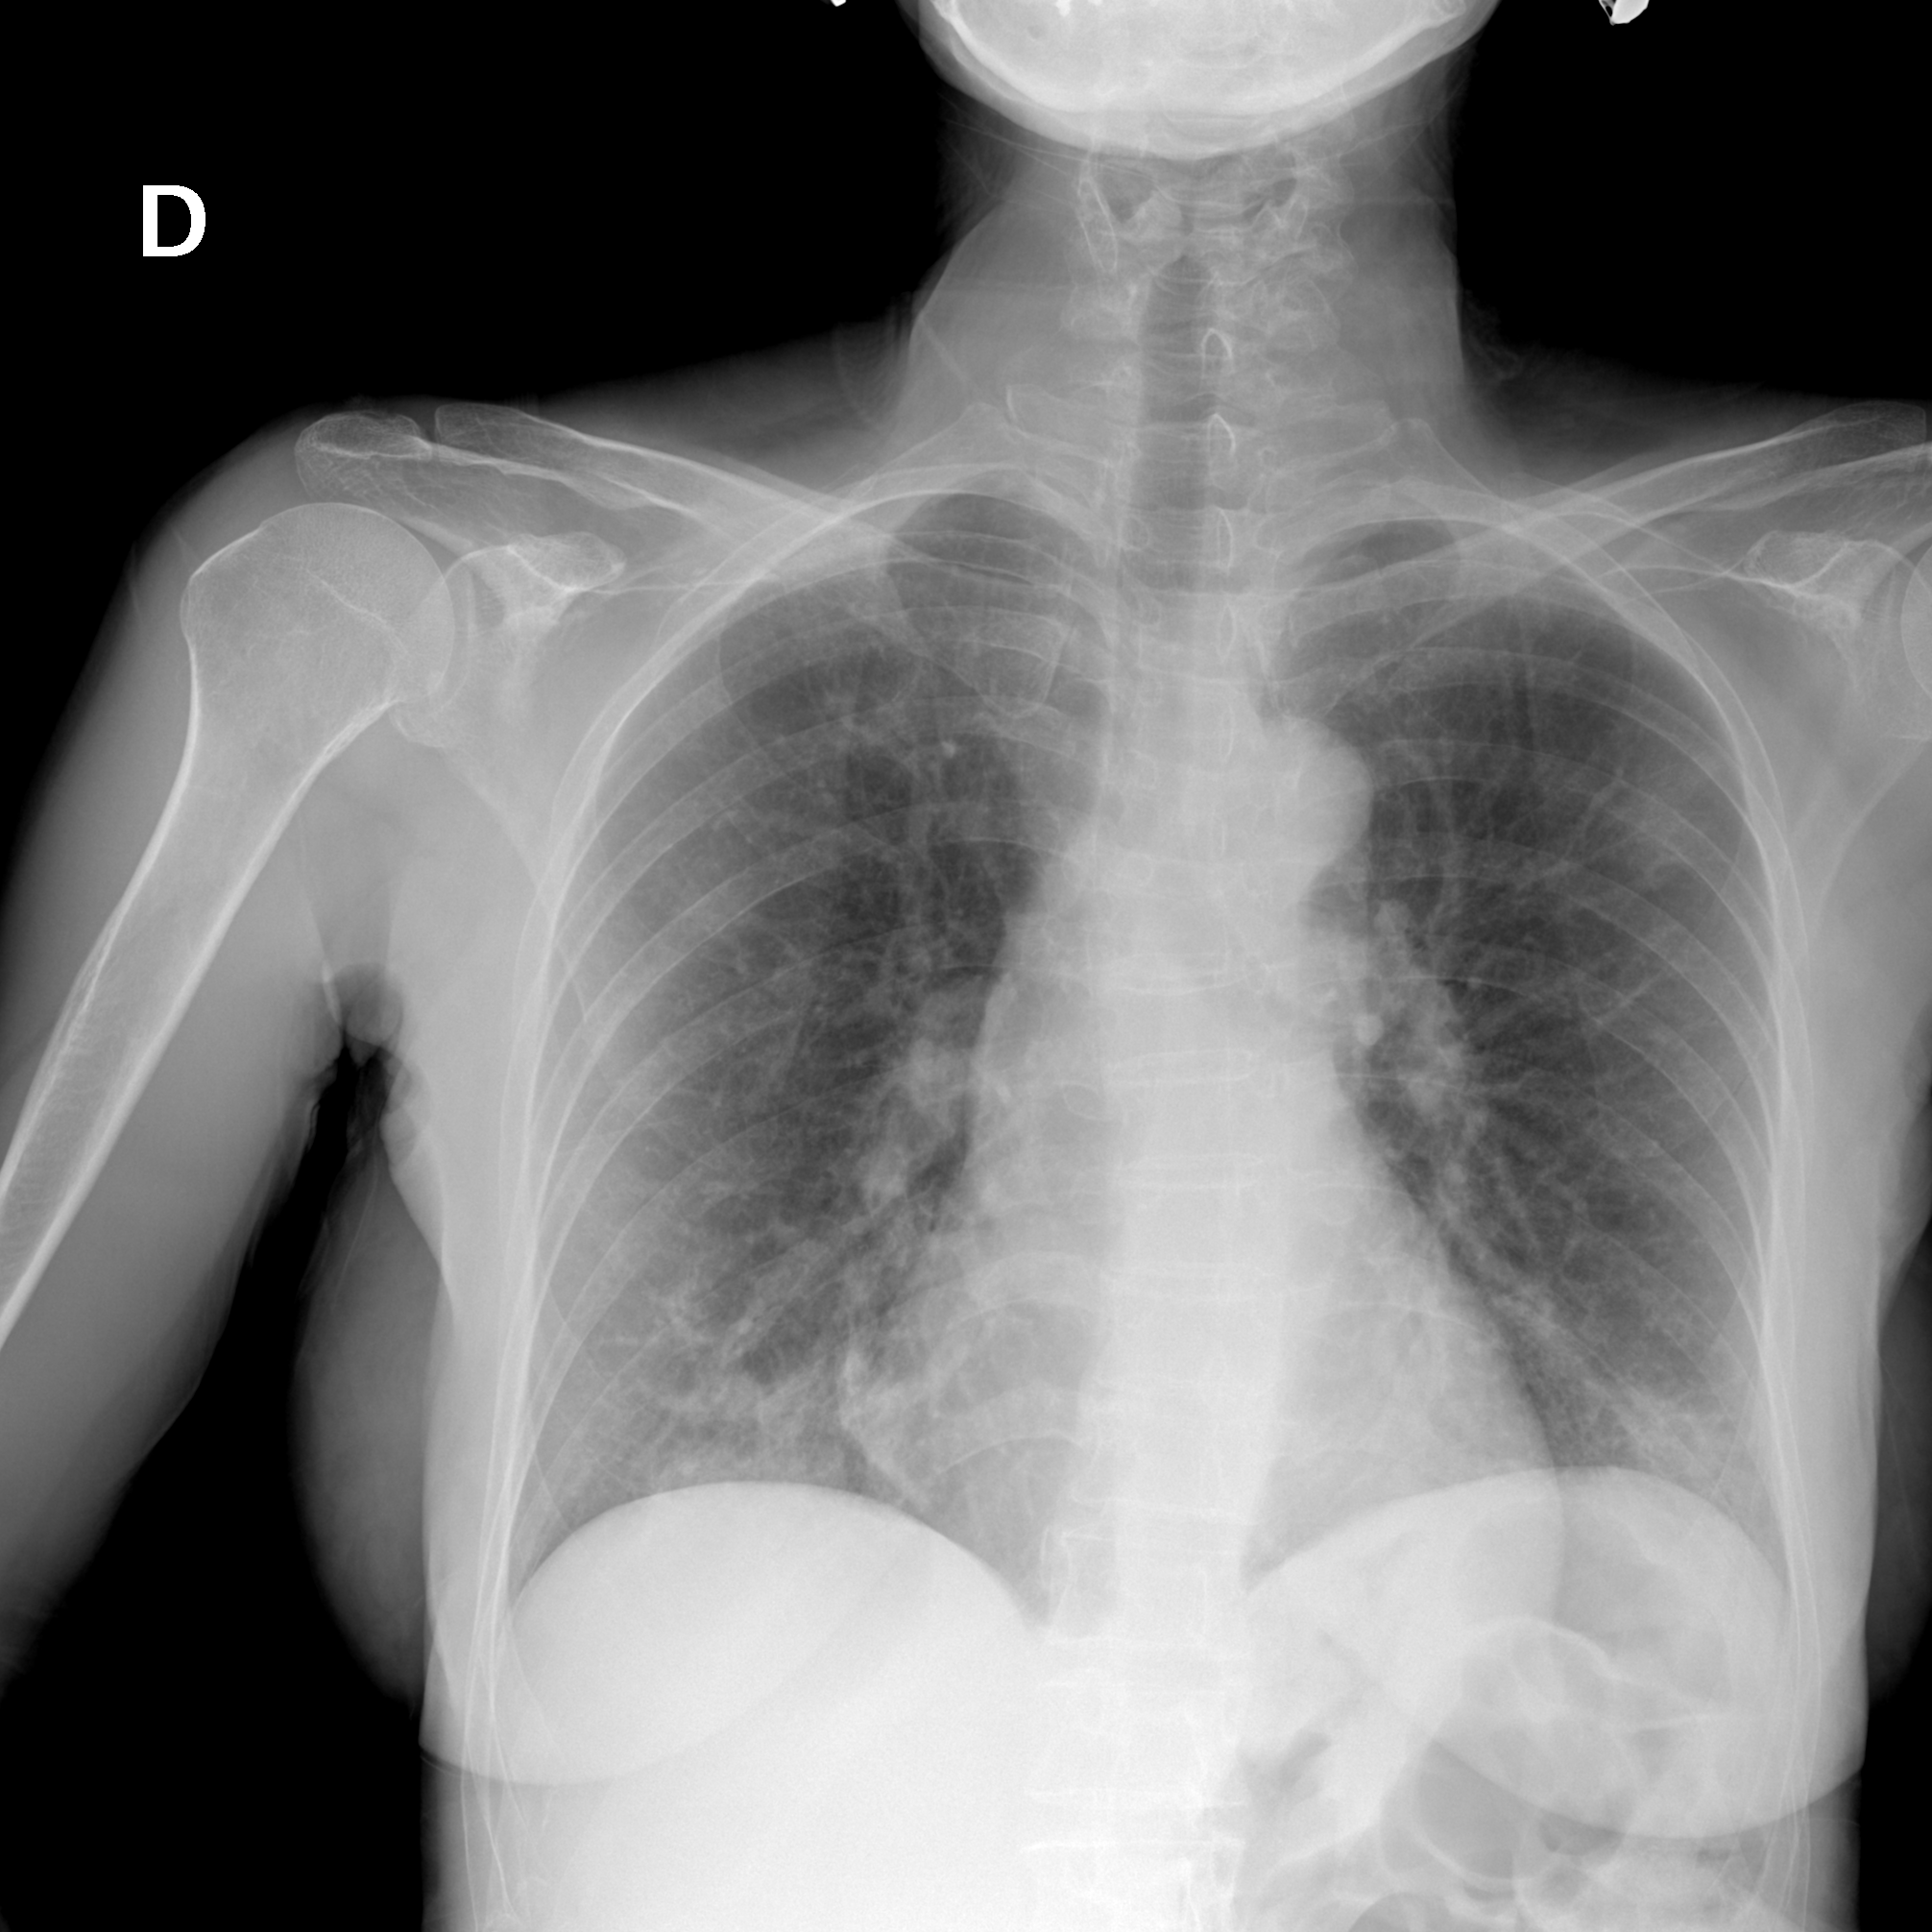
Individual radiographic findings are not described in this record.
Chest X-ray, AP (anteroposterior) projection.
Laboratory testing of a nasopharyngeal swab was positive for SARS-CoV-2.